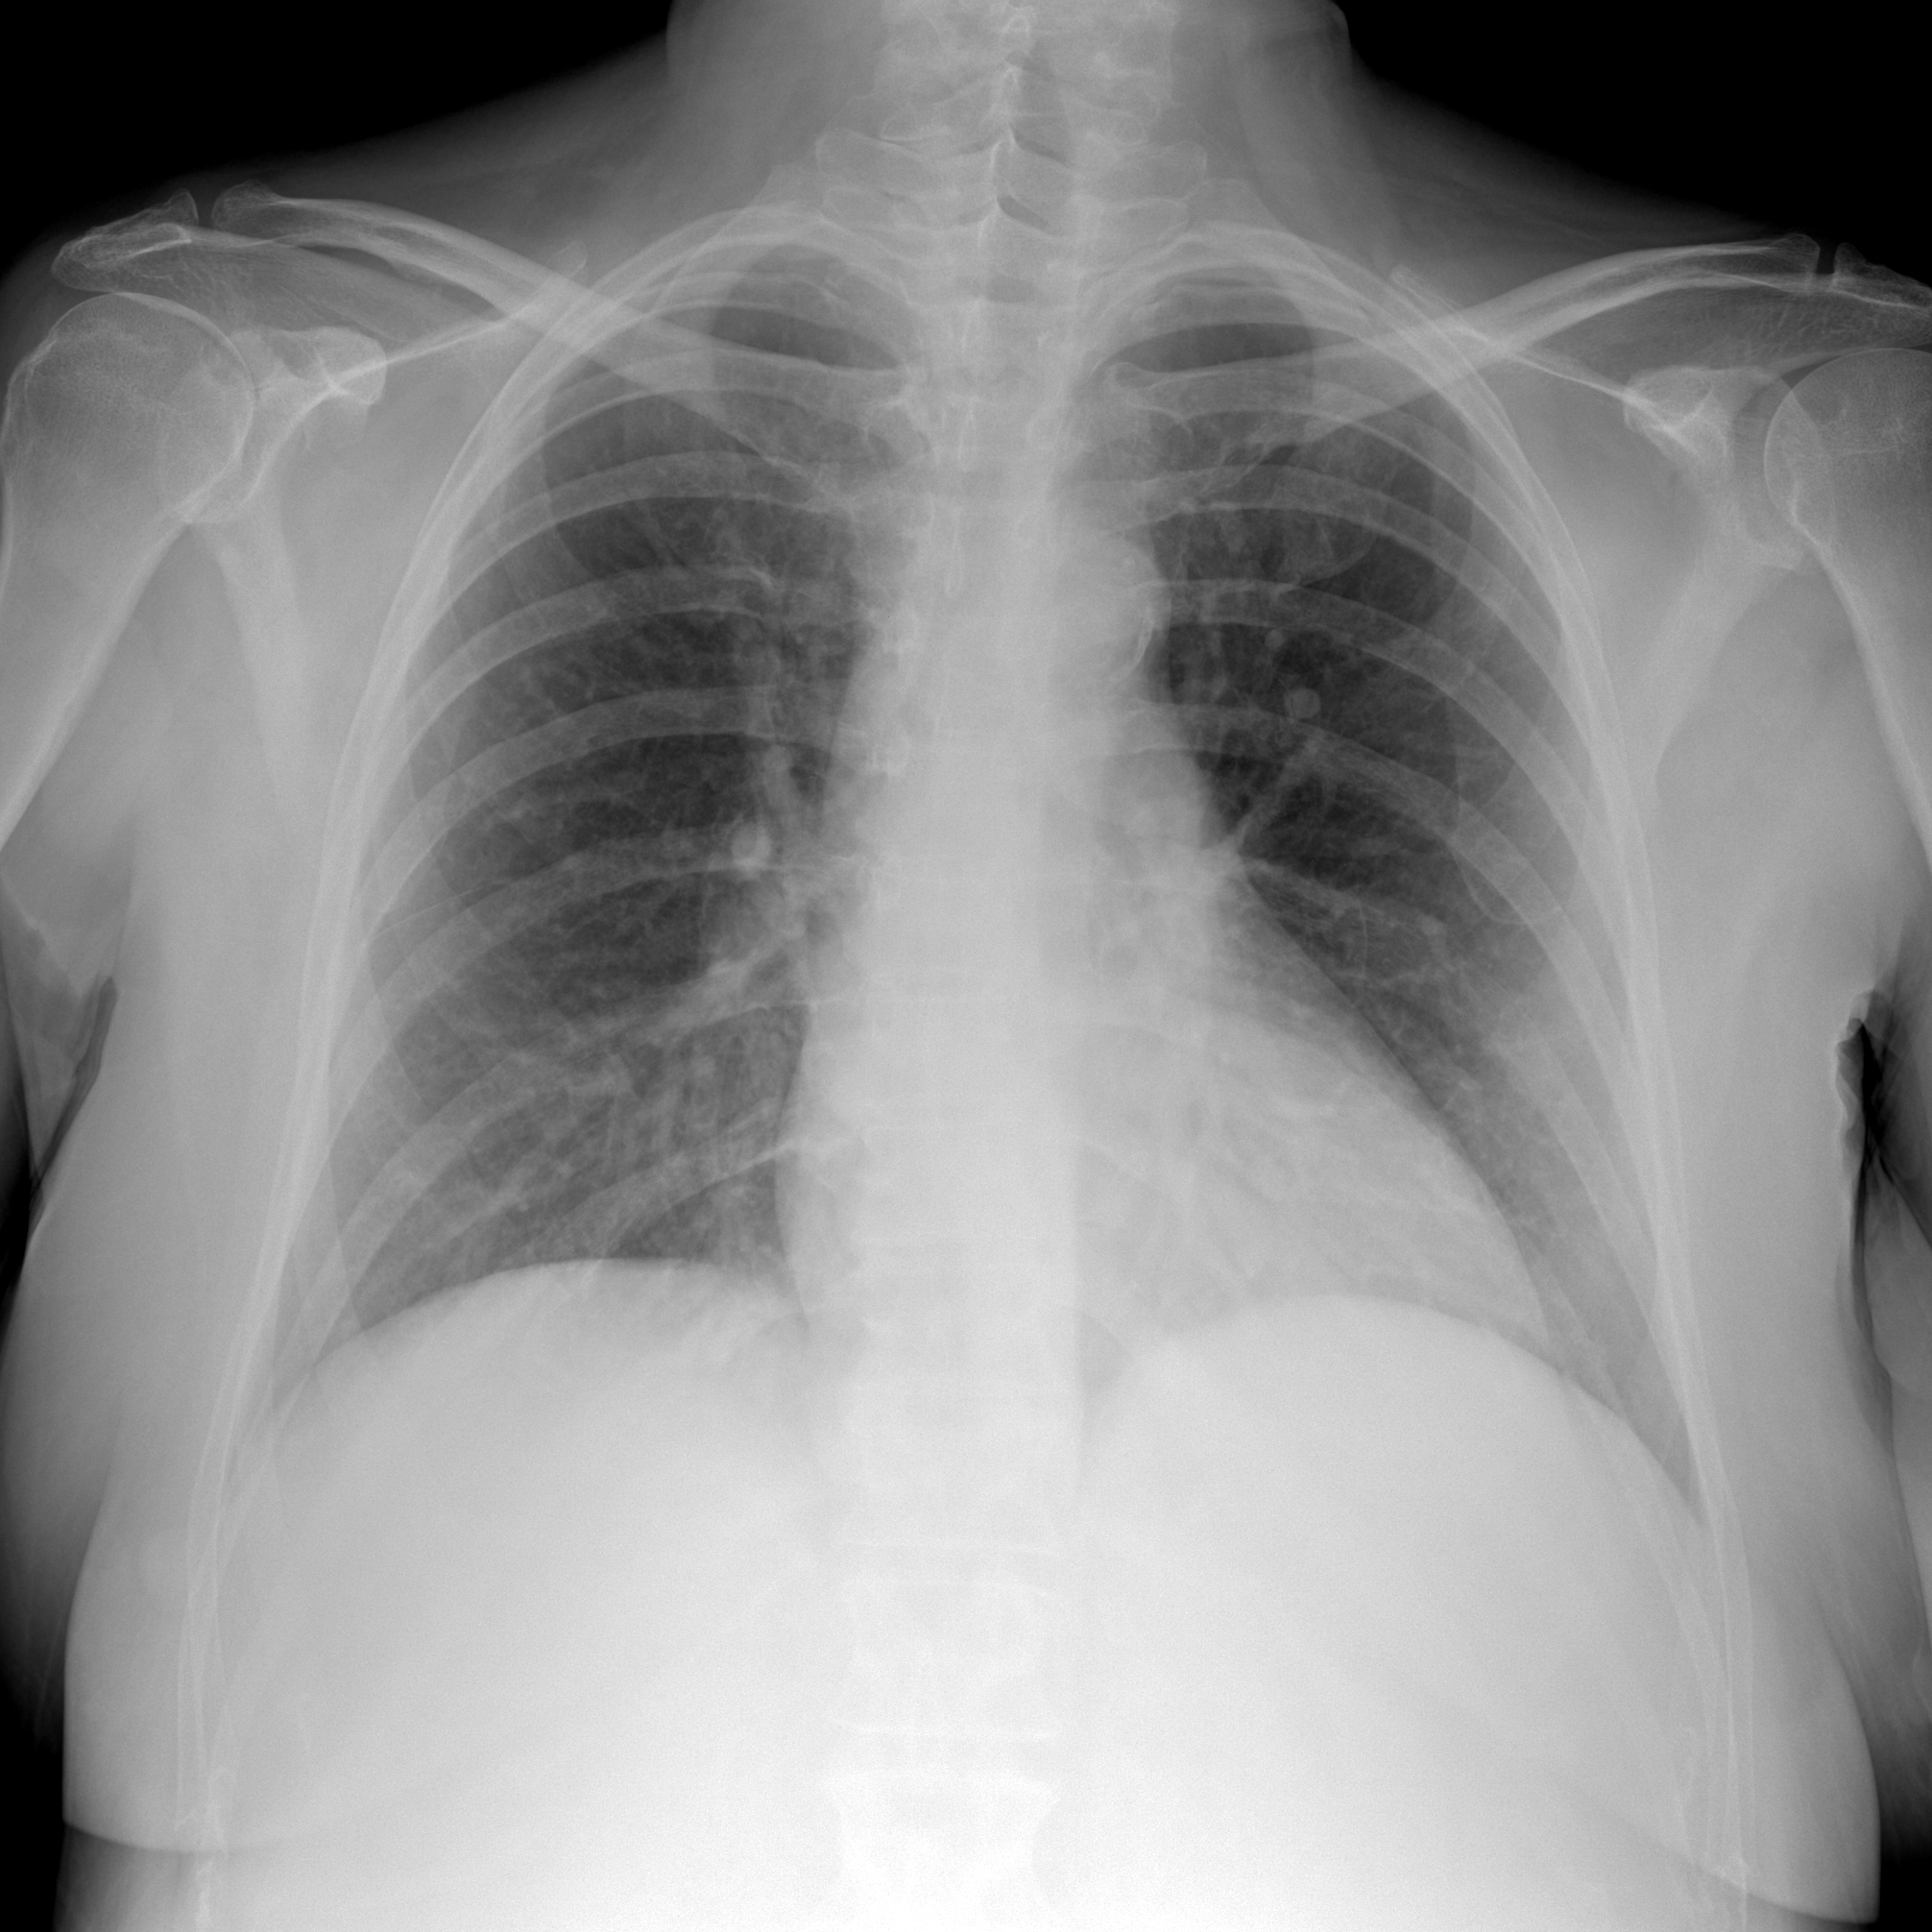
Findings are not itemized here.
Examination: chest radiograph.
The patient tested negative for COVID-19 on a nasopharyngeal swab.
According to the record, there is no apparent lung pathology.